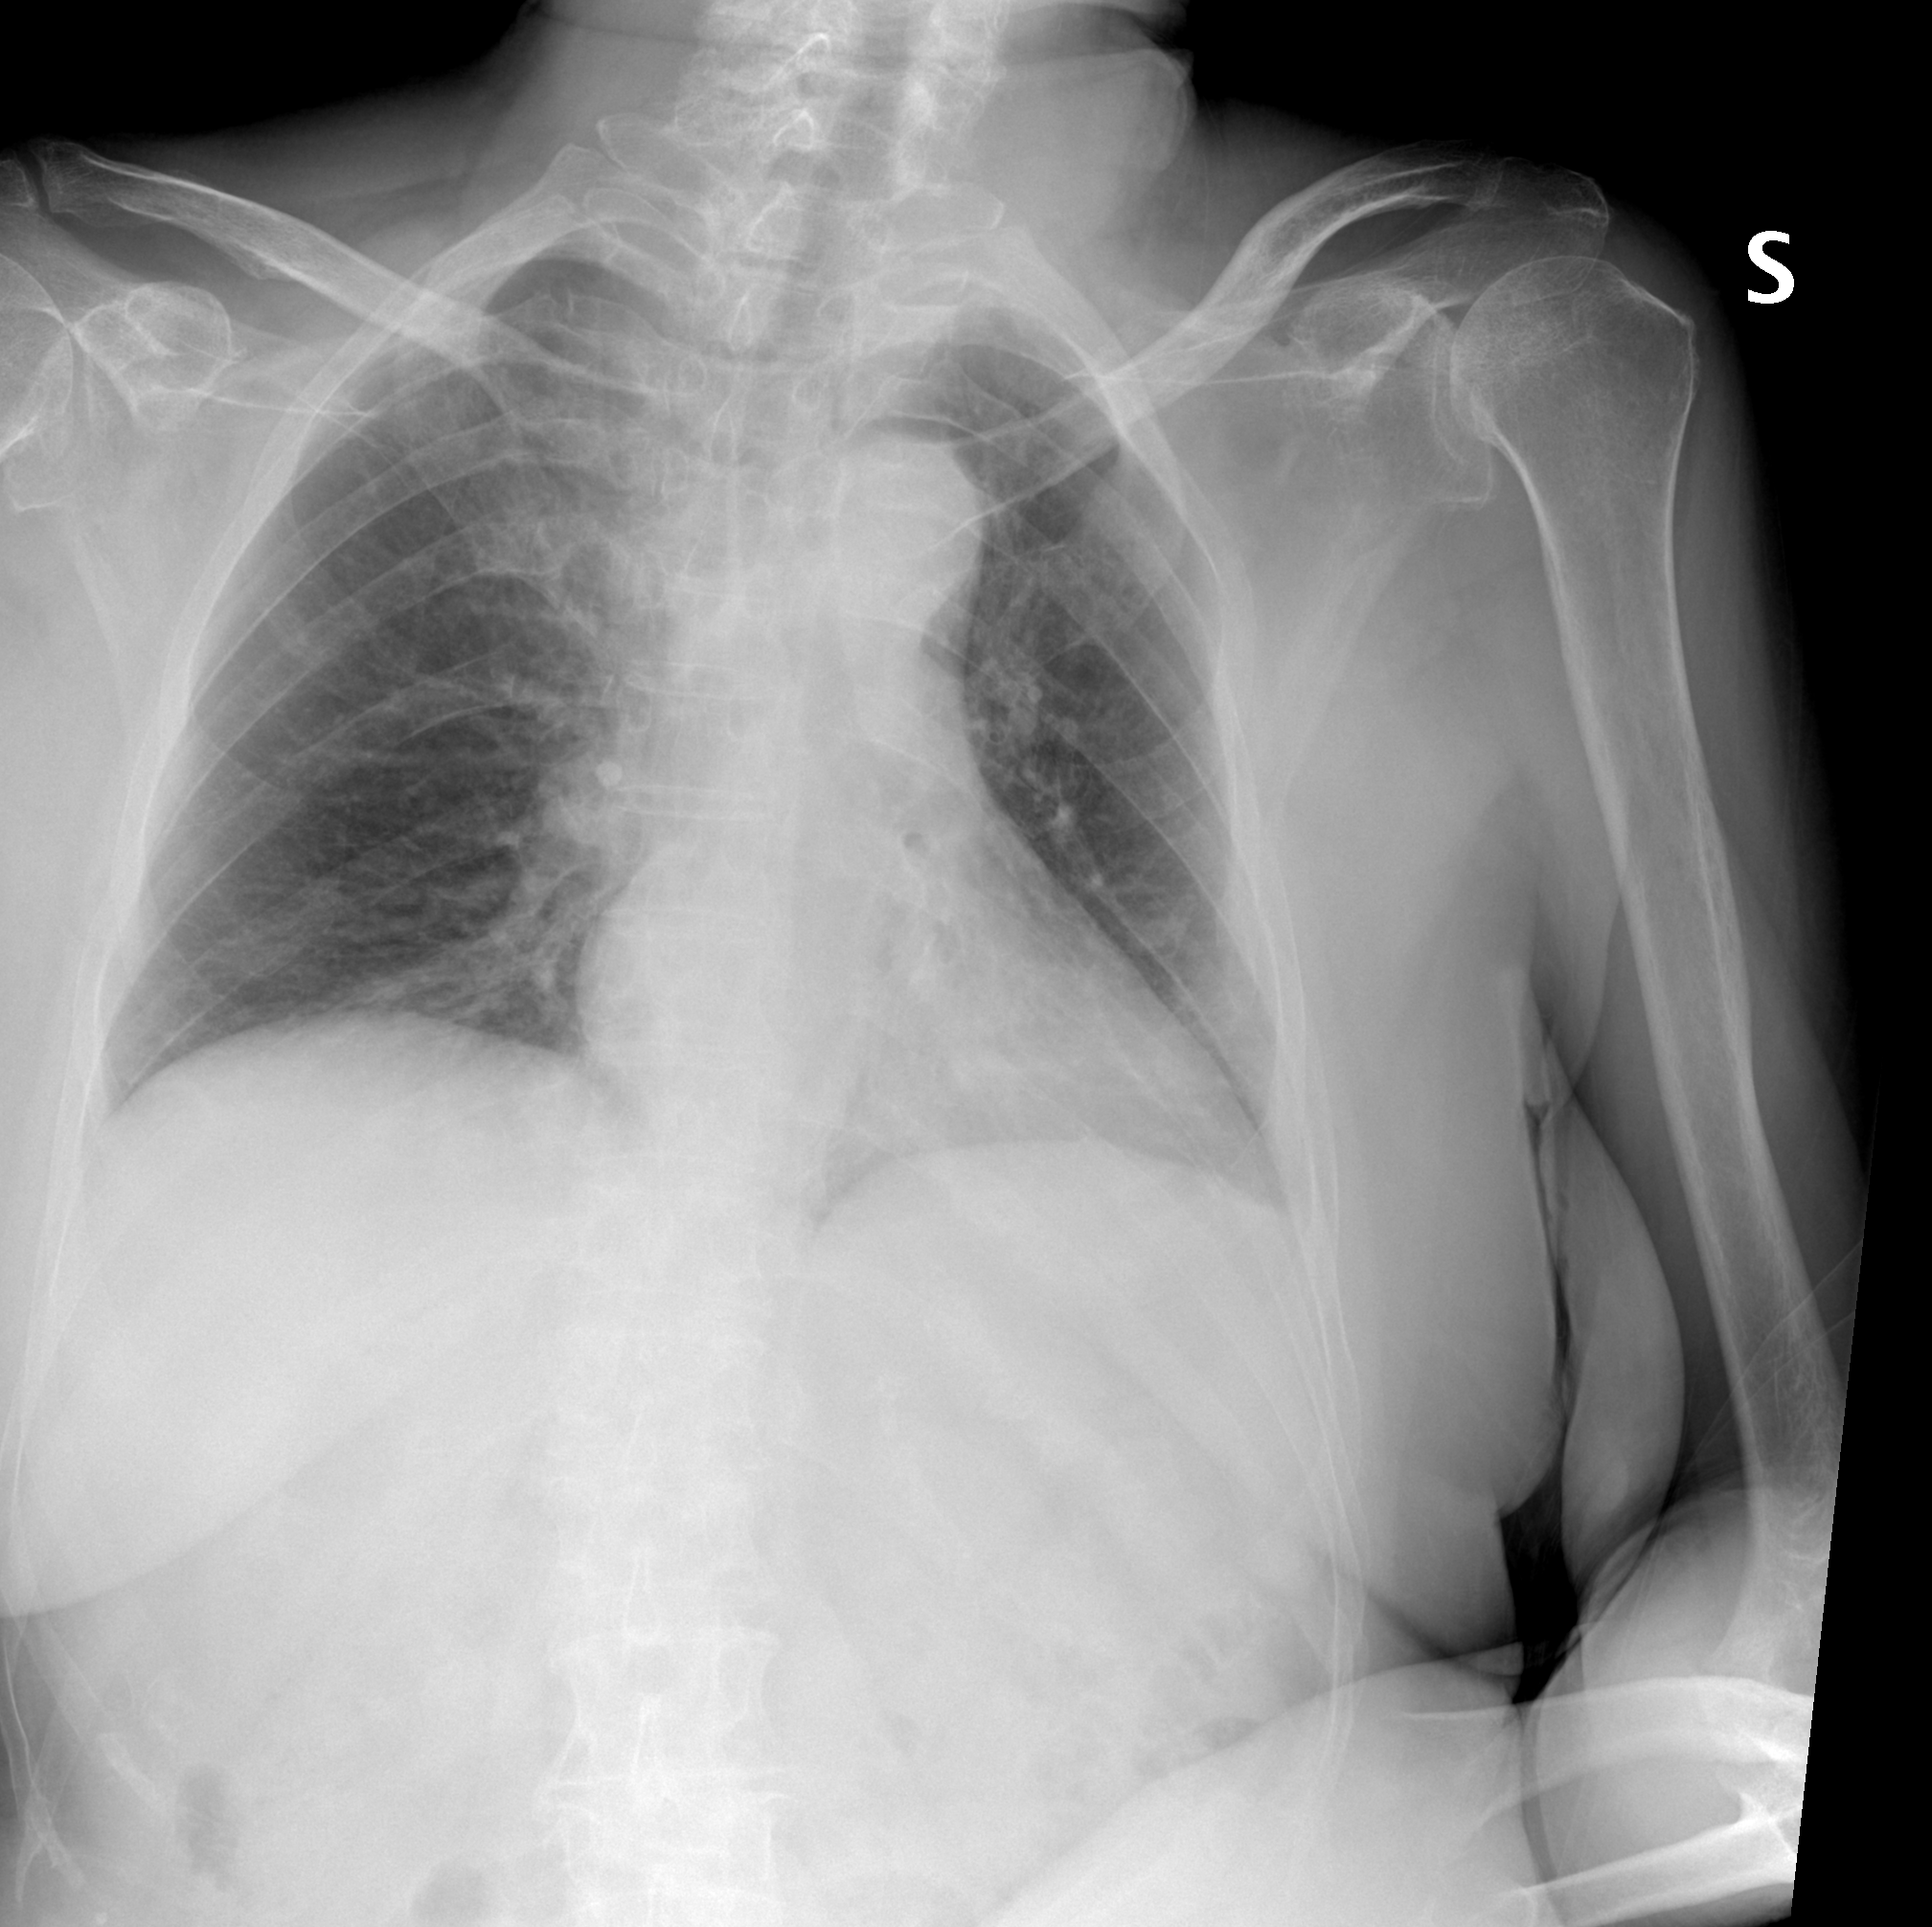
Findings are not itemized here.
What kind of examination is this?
CXR, AP (anteroposterior).
Laboratory testing of a nasopharyngeal swab was positive for SARS-CoV-2.